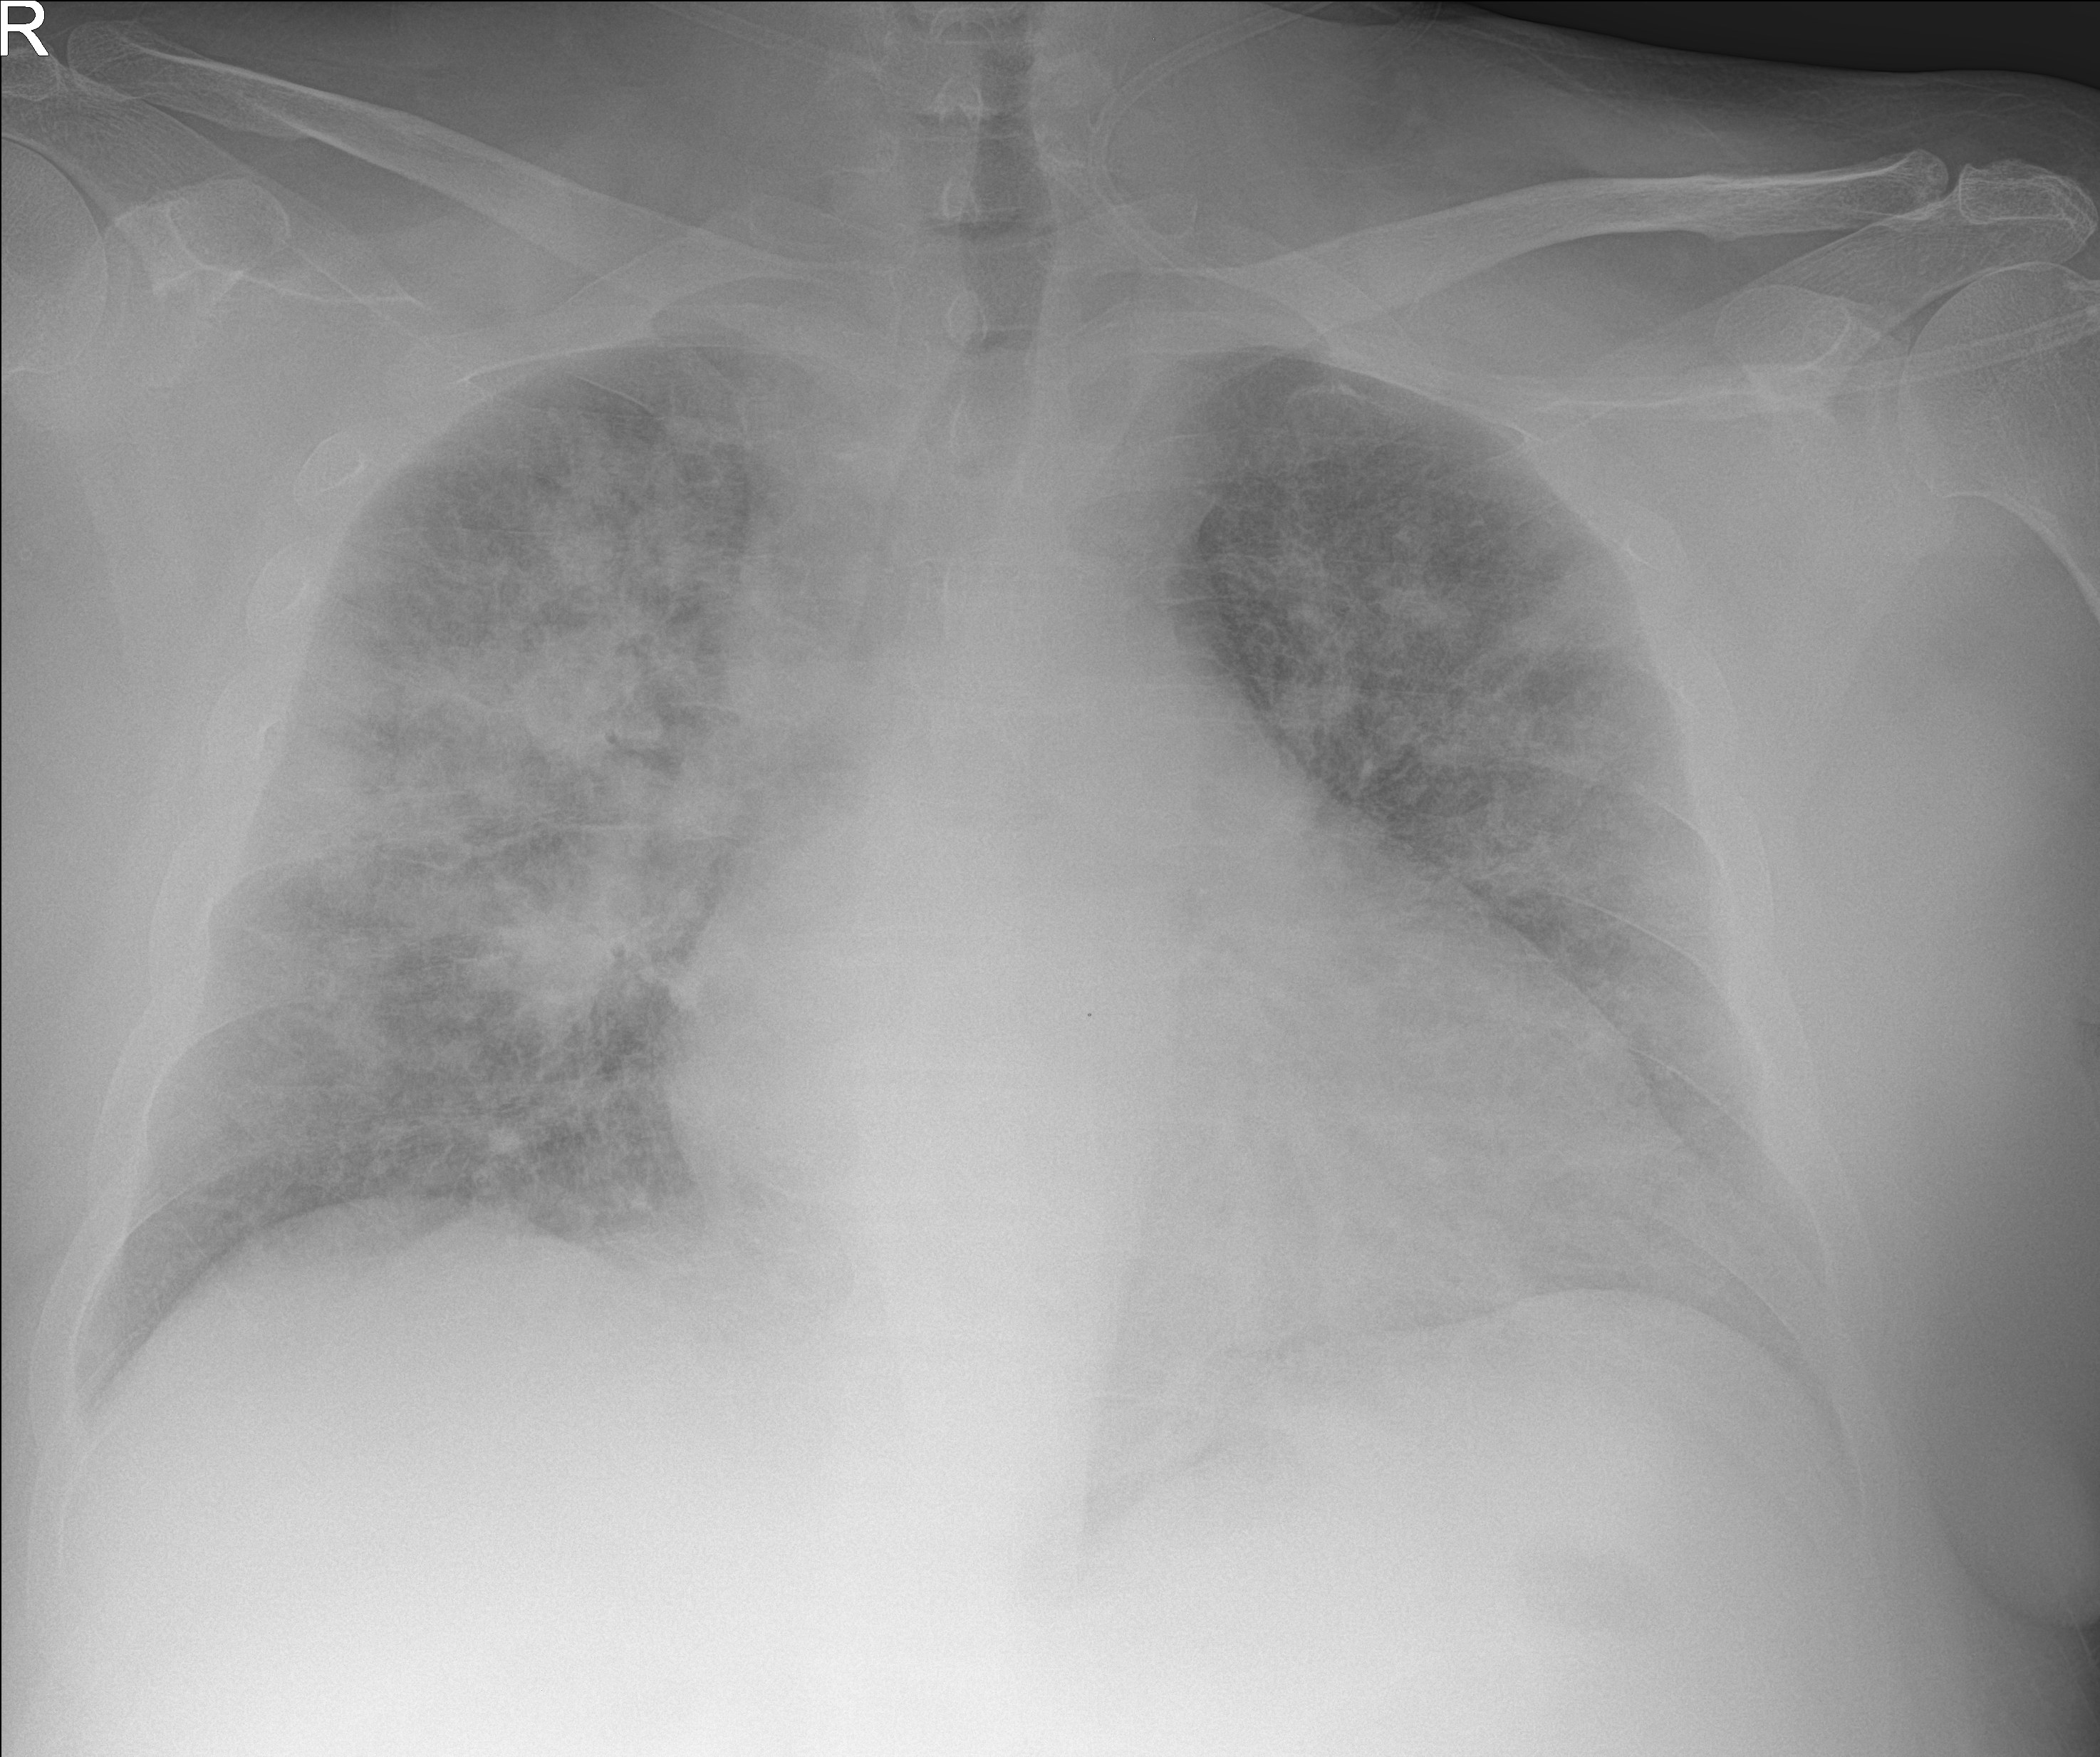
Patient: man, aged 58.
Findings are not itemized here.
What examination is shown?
Examination: chest radiograph, single AP view.
The nasopharyngeal swab was positive for SARS-CoV-2.